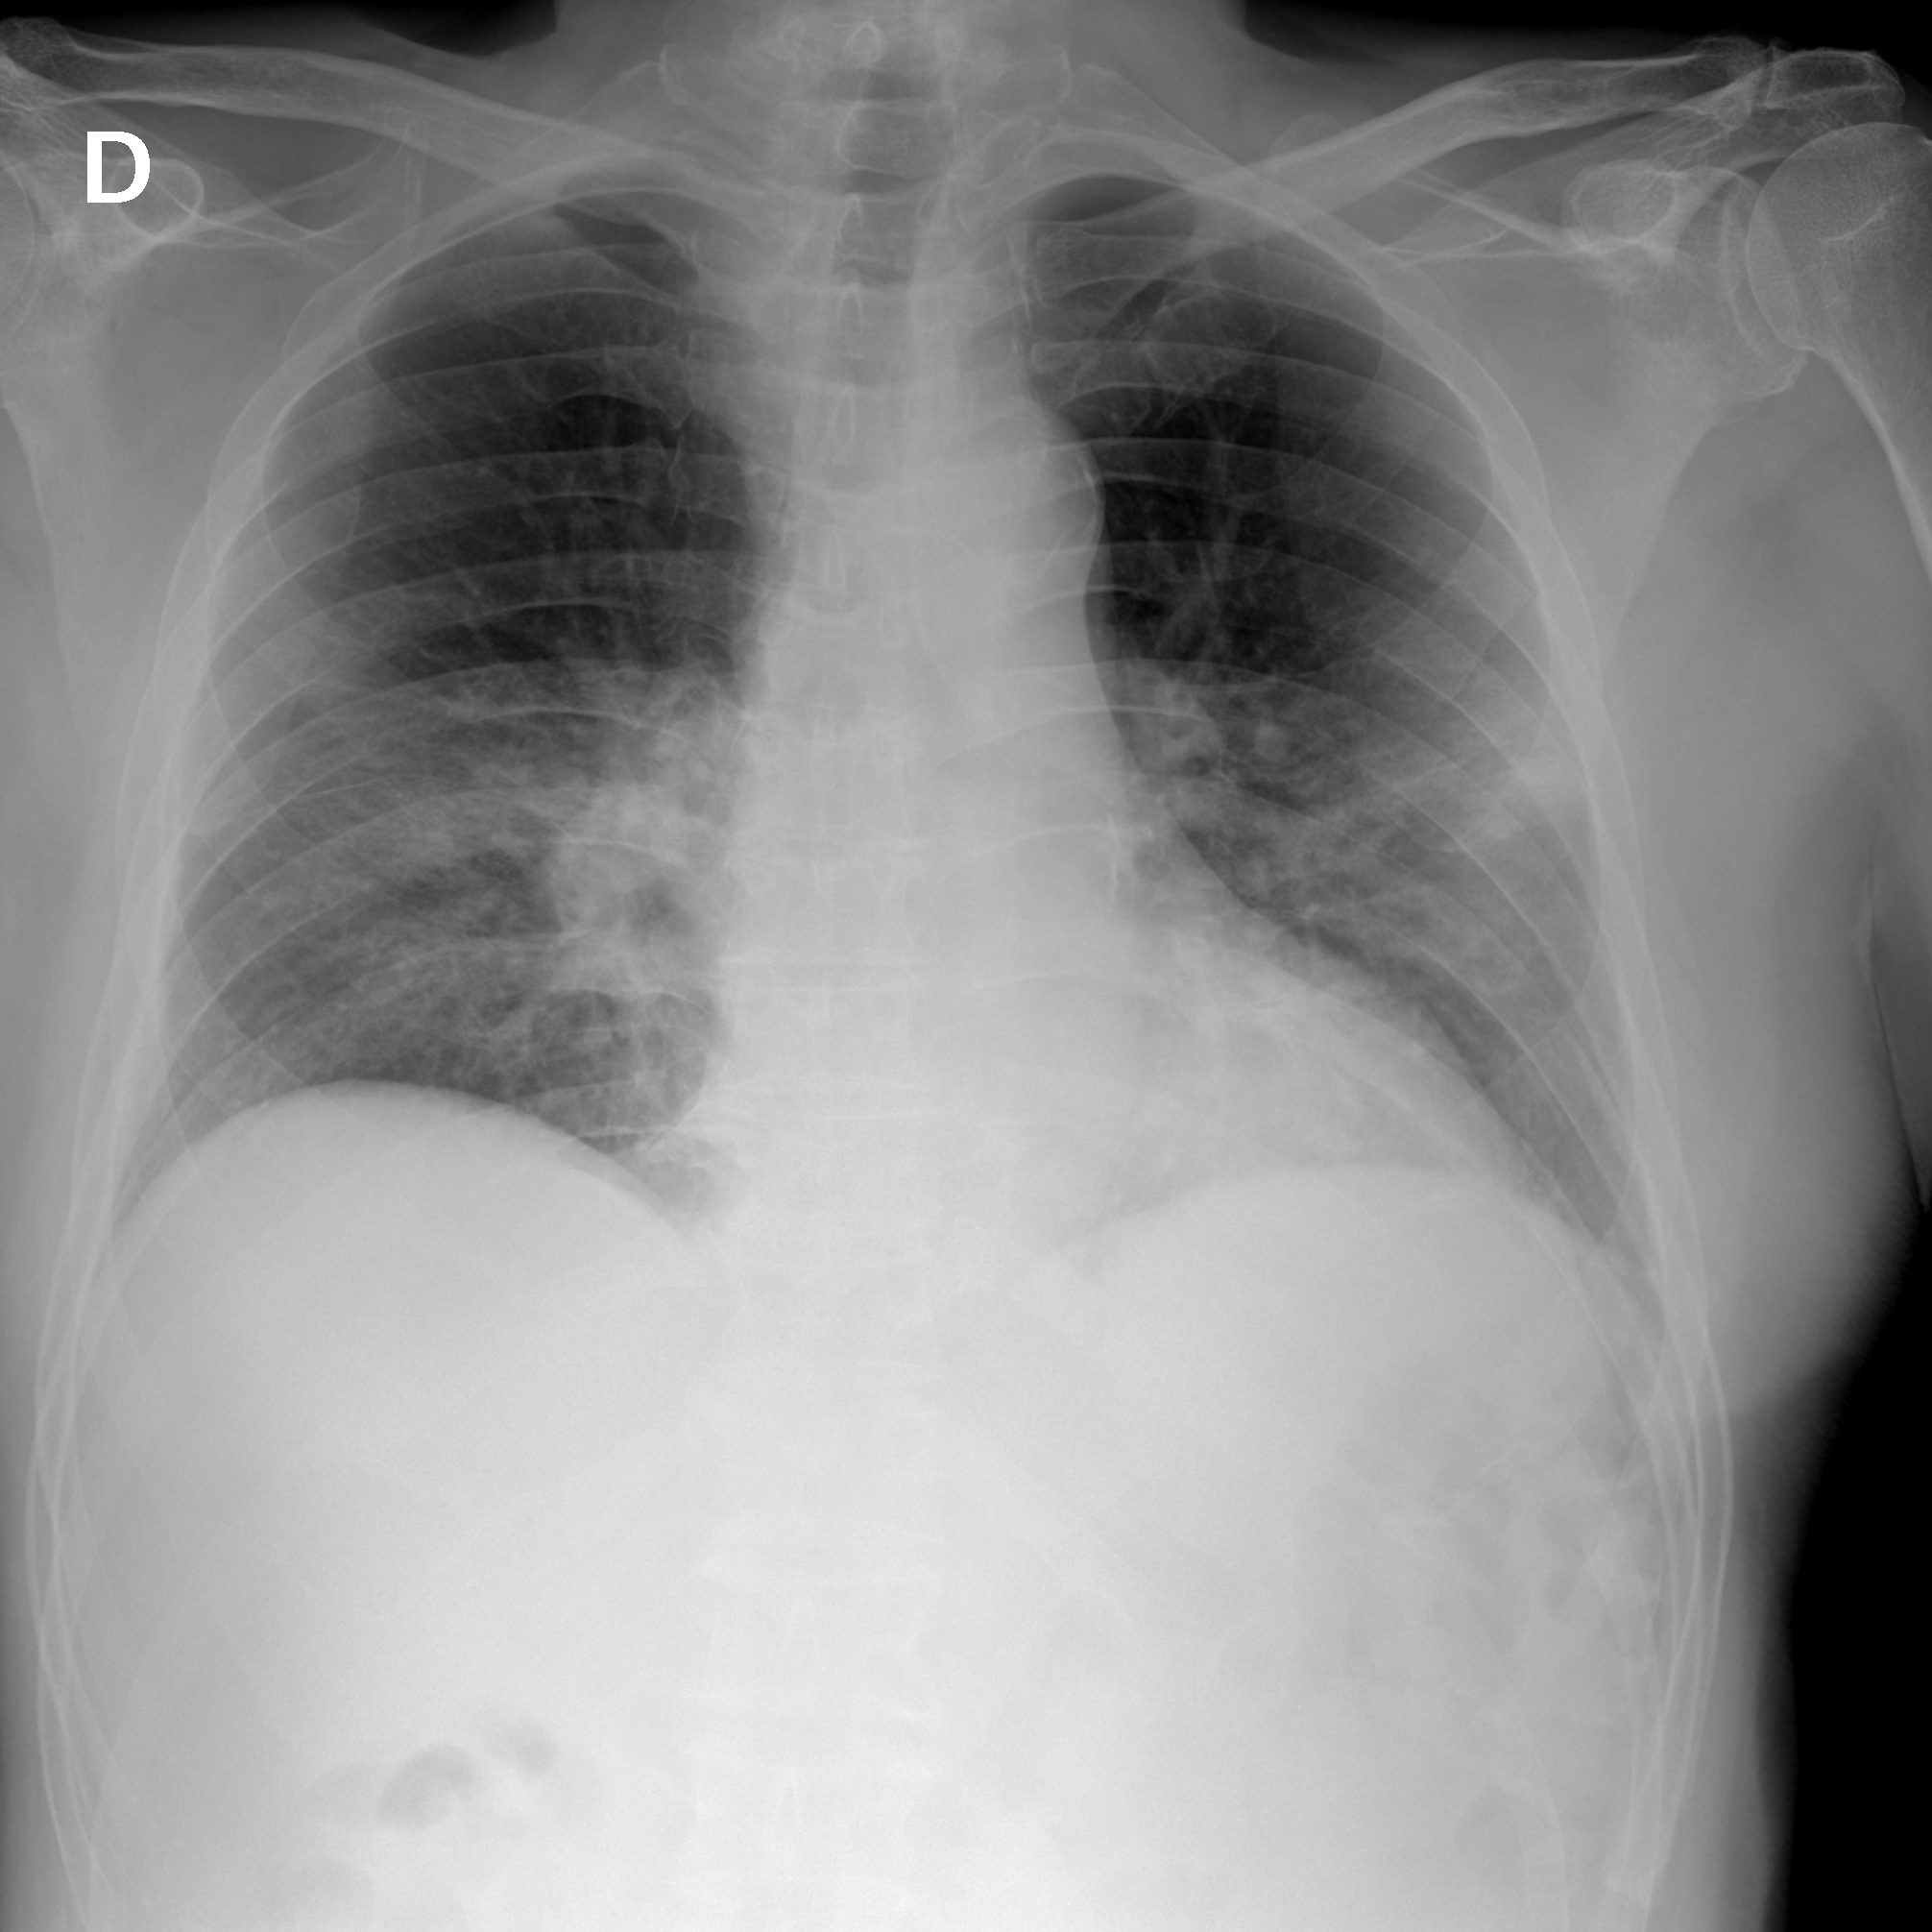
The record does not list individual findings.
Plain film of the chest, AP view.
COVID-19 swab result:
Positive.